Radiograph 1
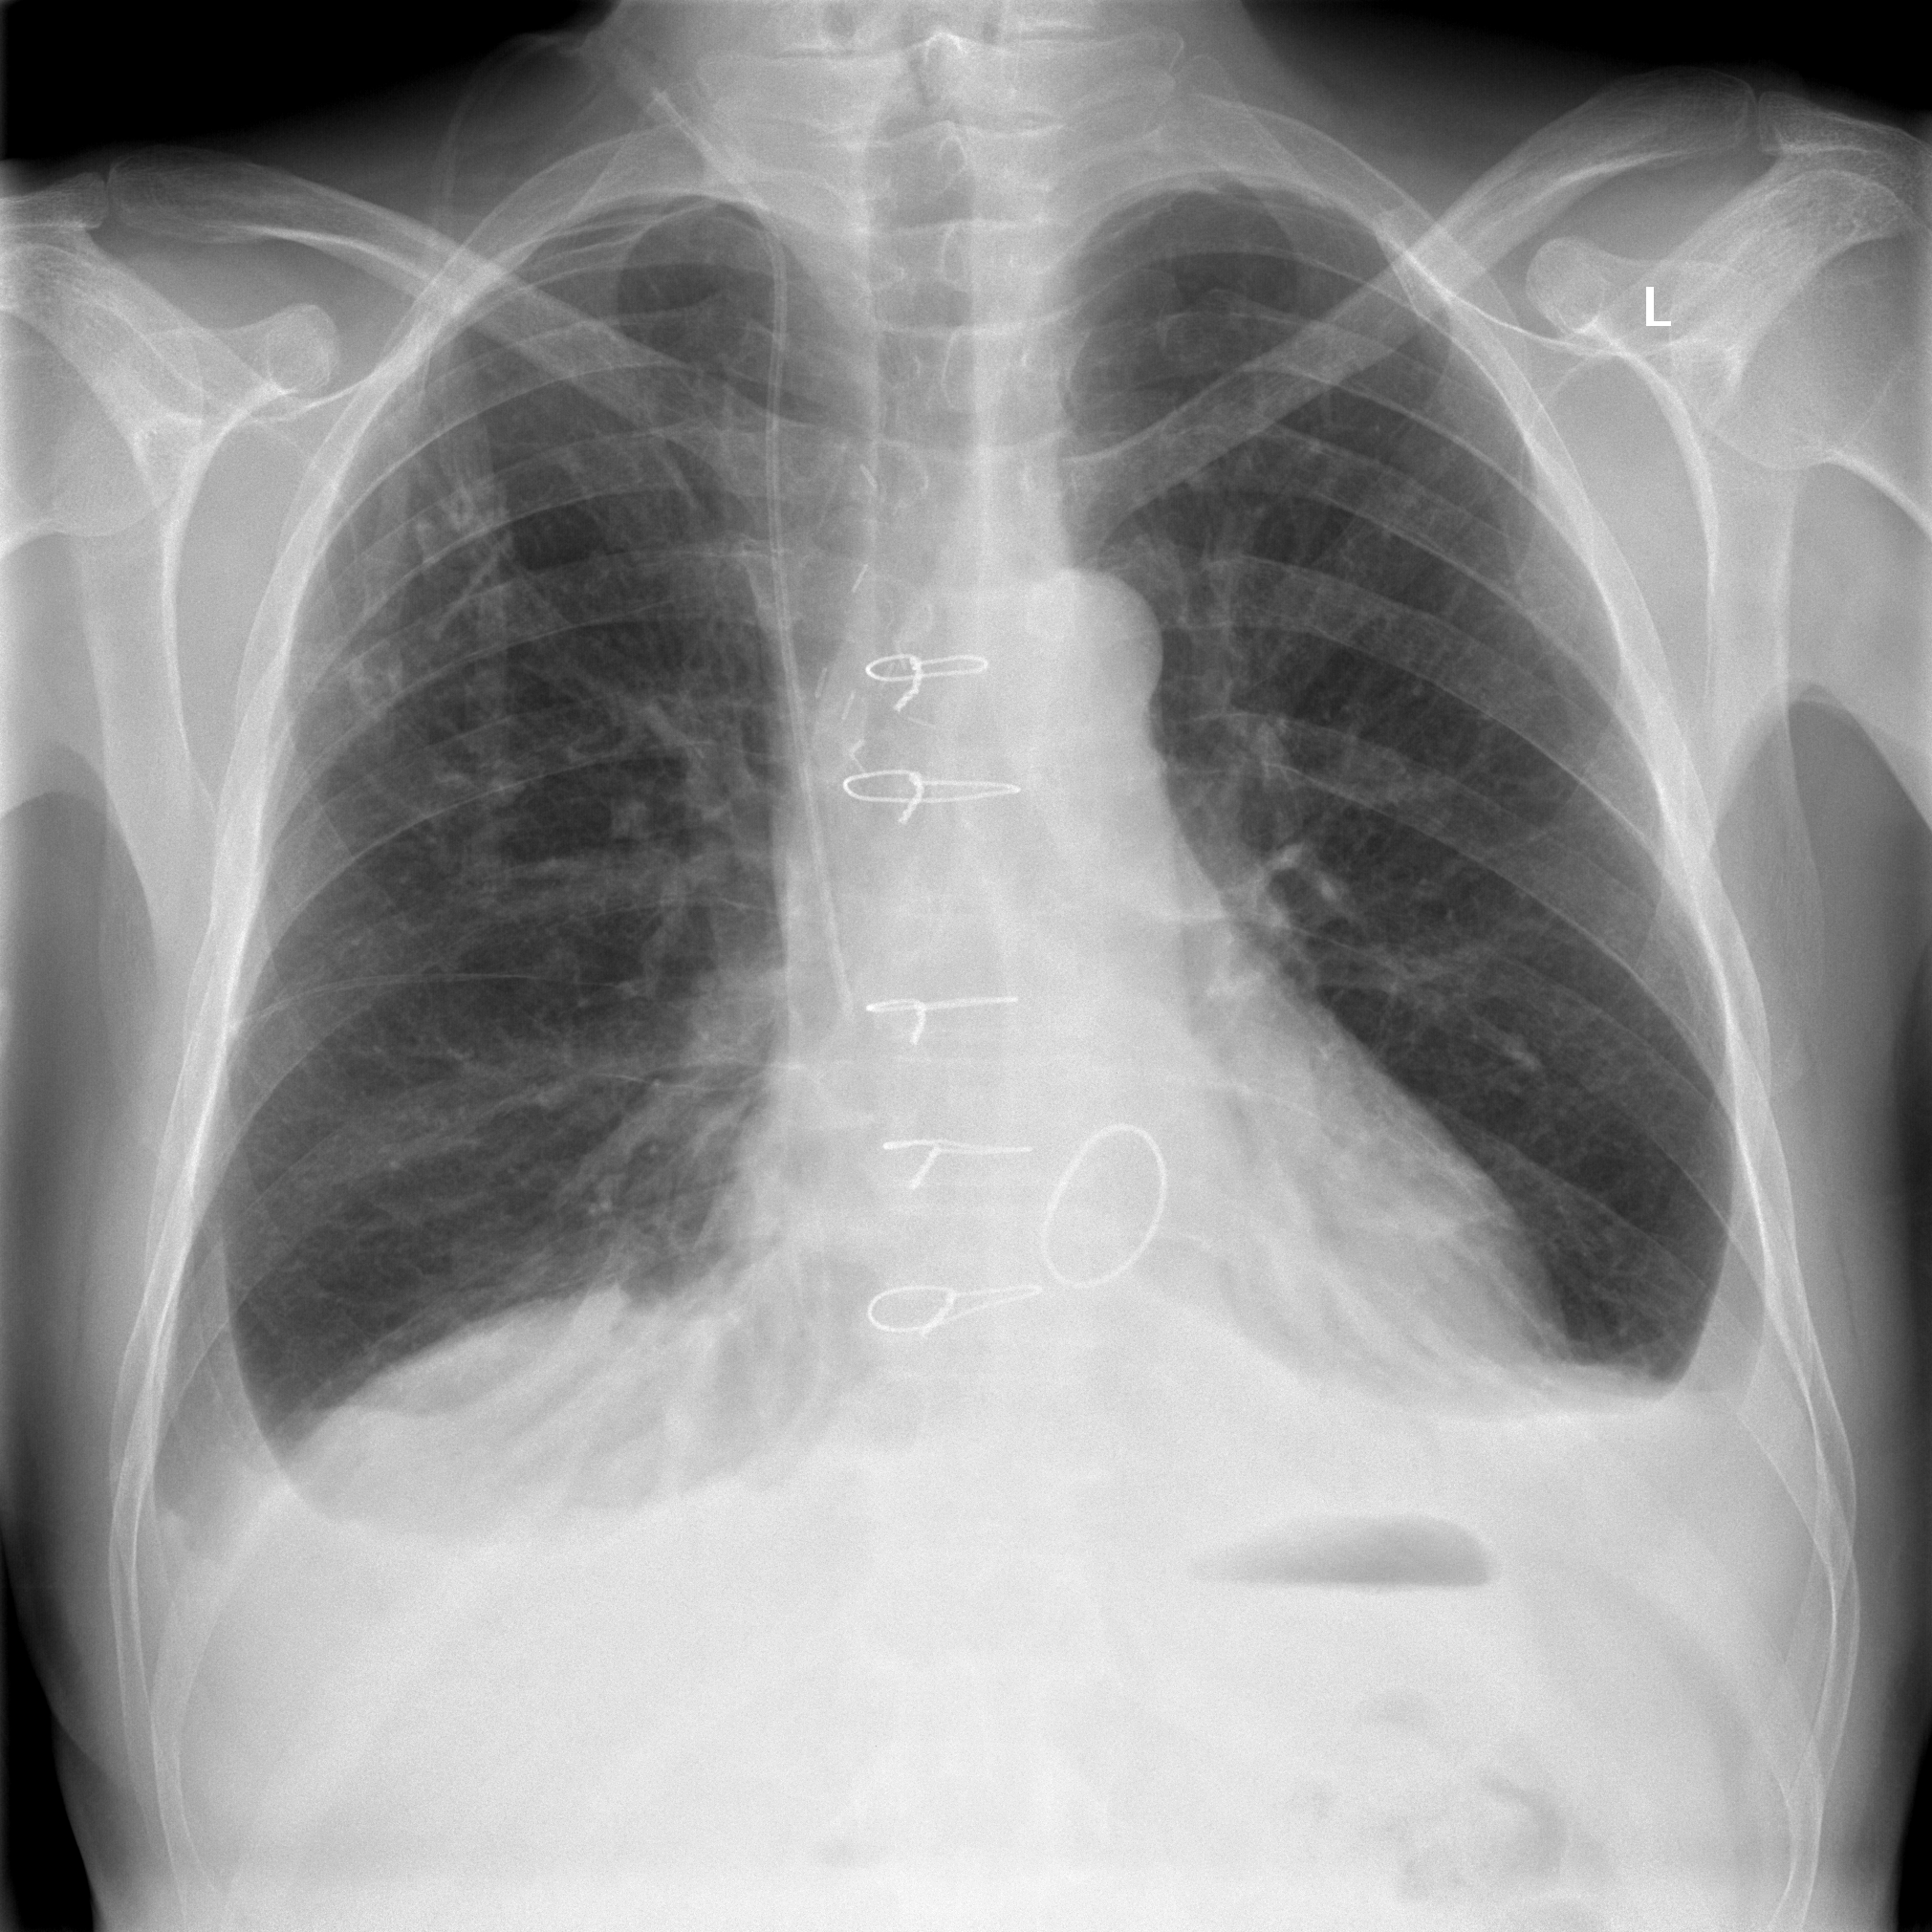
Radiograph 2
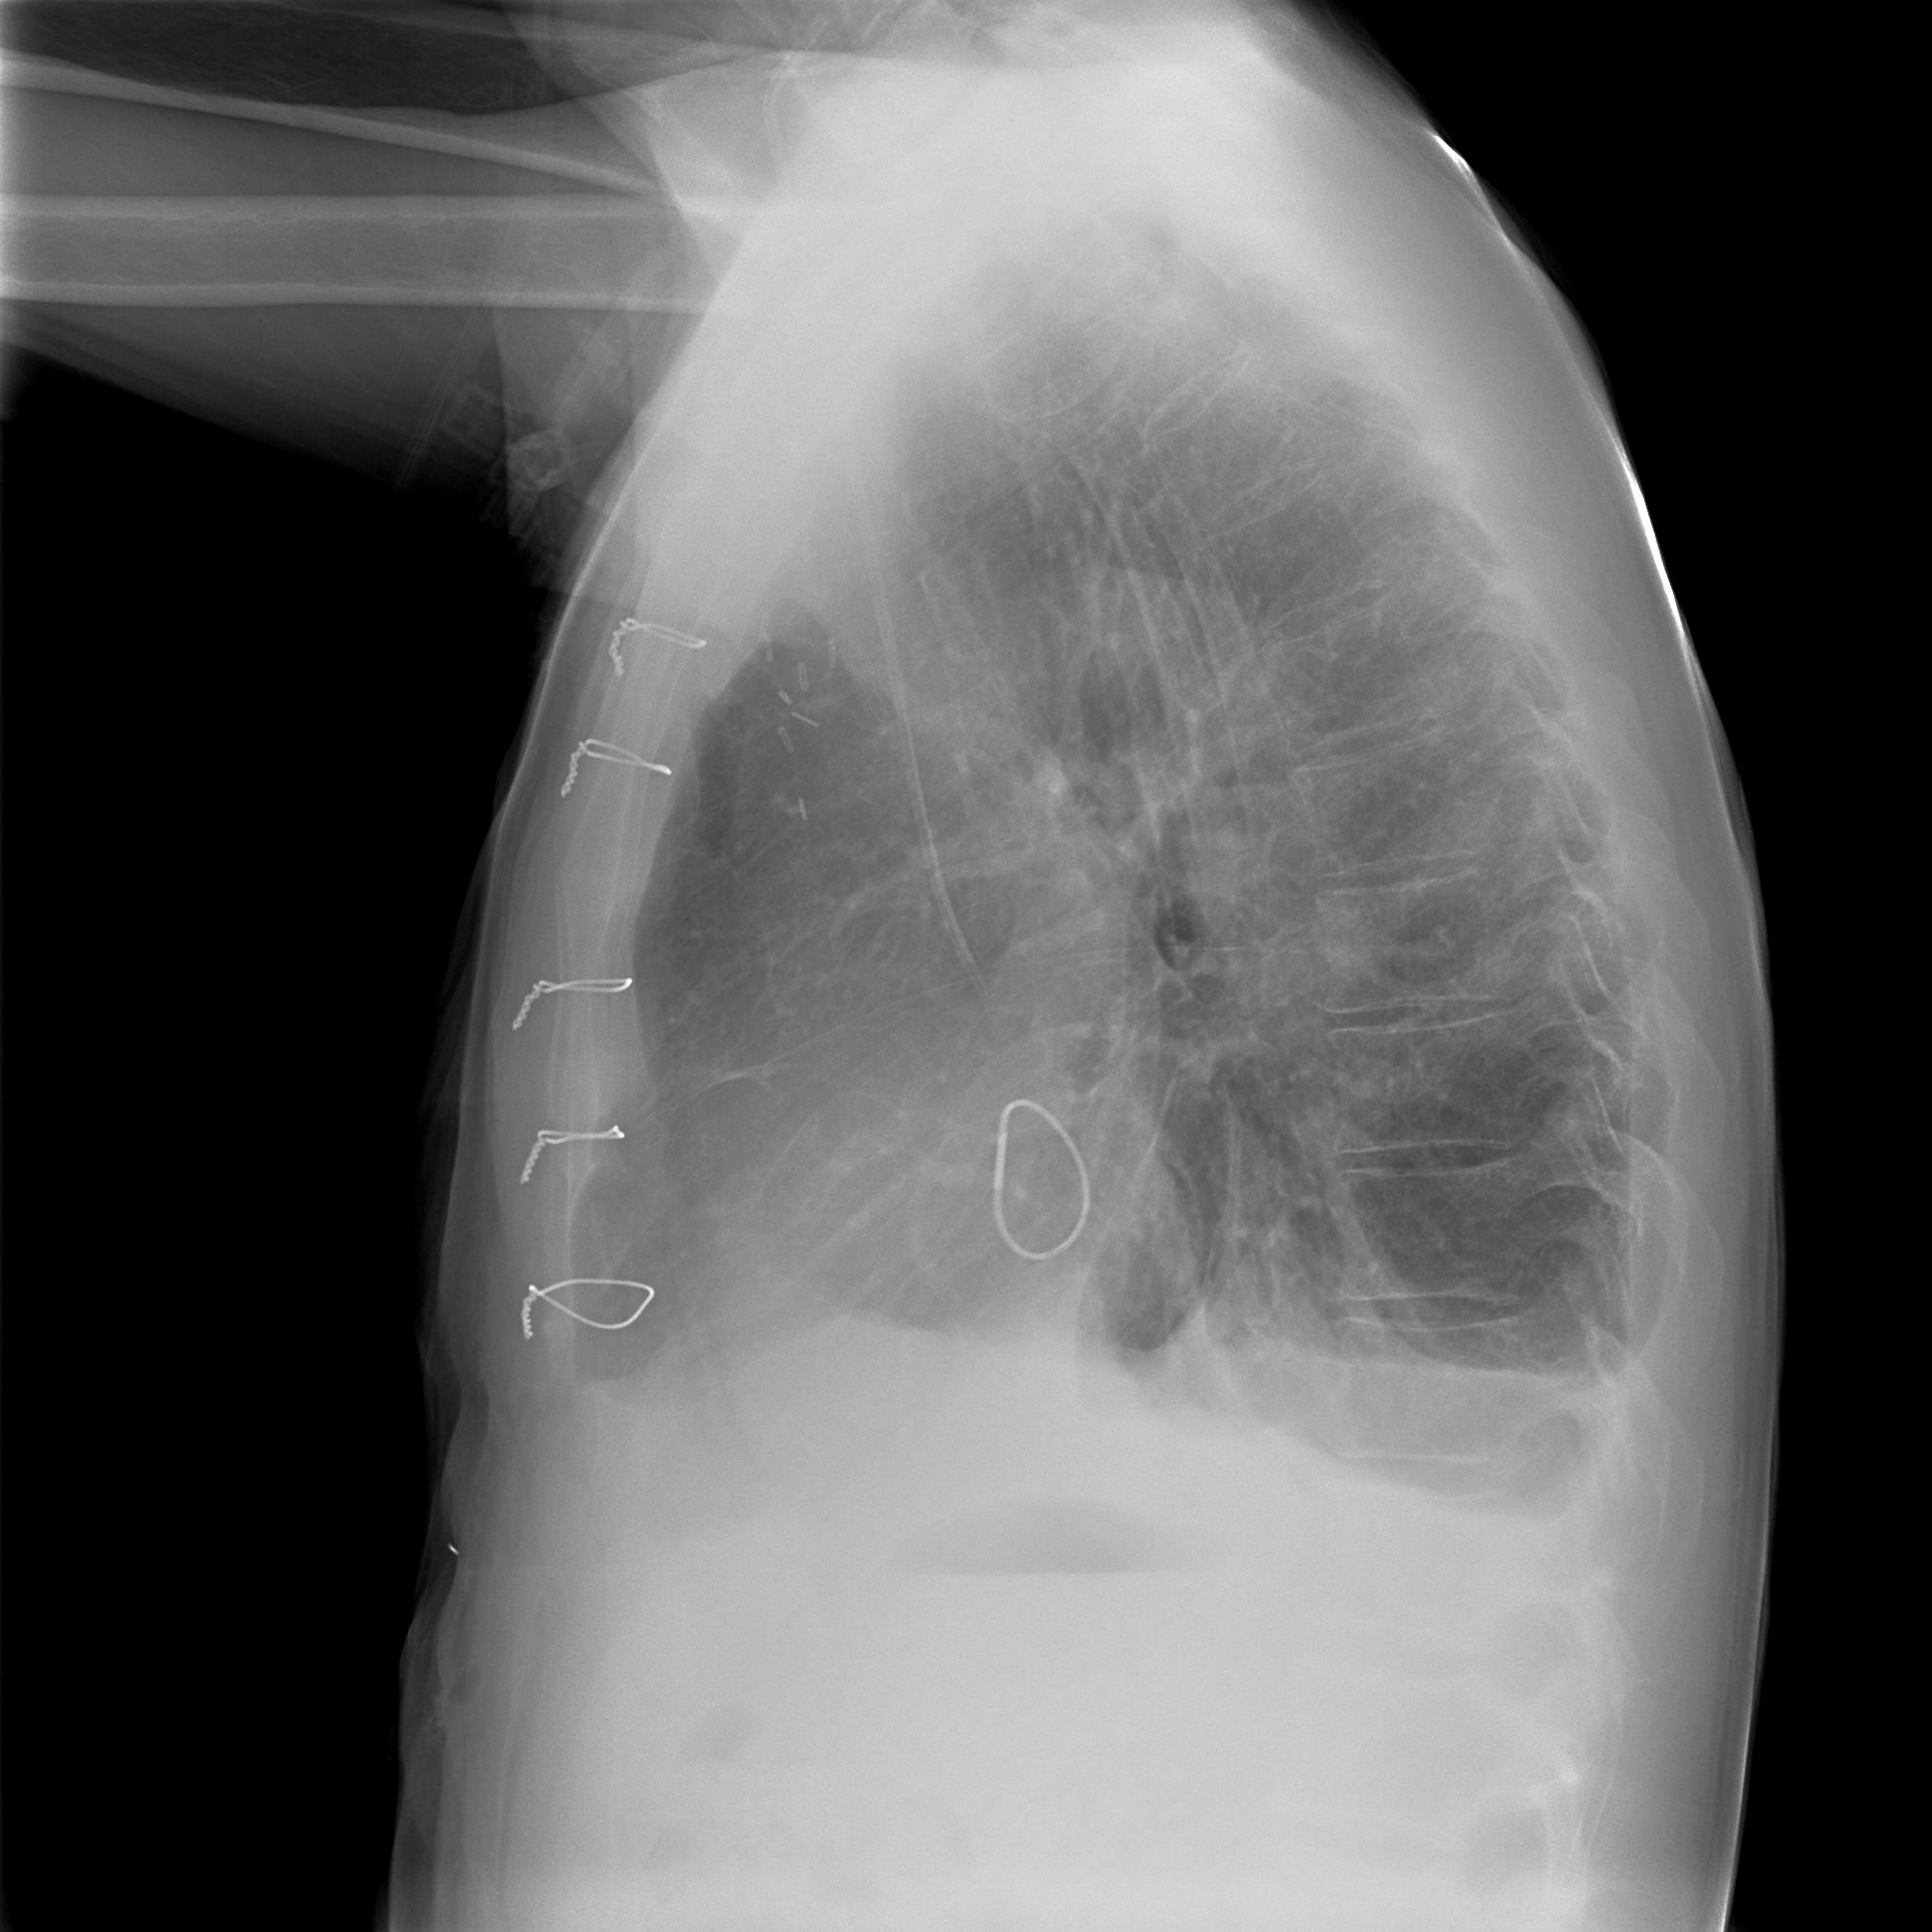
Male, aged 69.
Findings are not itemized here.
Chest radiographs from one examination: PA (Radiograph 1), lateral (Radiograph 2).
A nasopharyngeal swab confirmed SARS-CoV-2 infection in this patient.
According to the record, there is no apparent lung pathology.